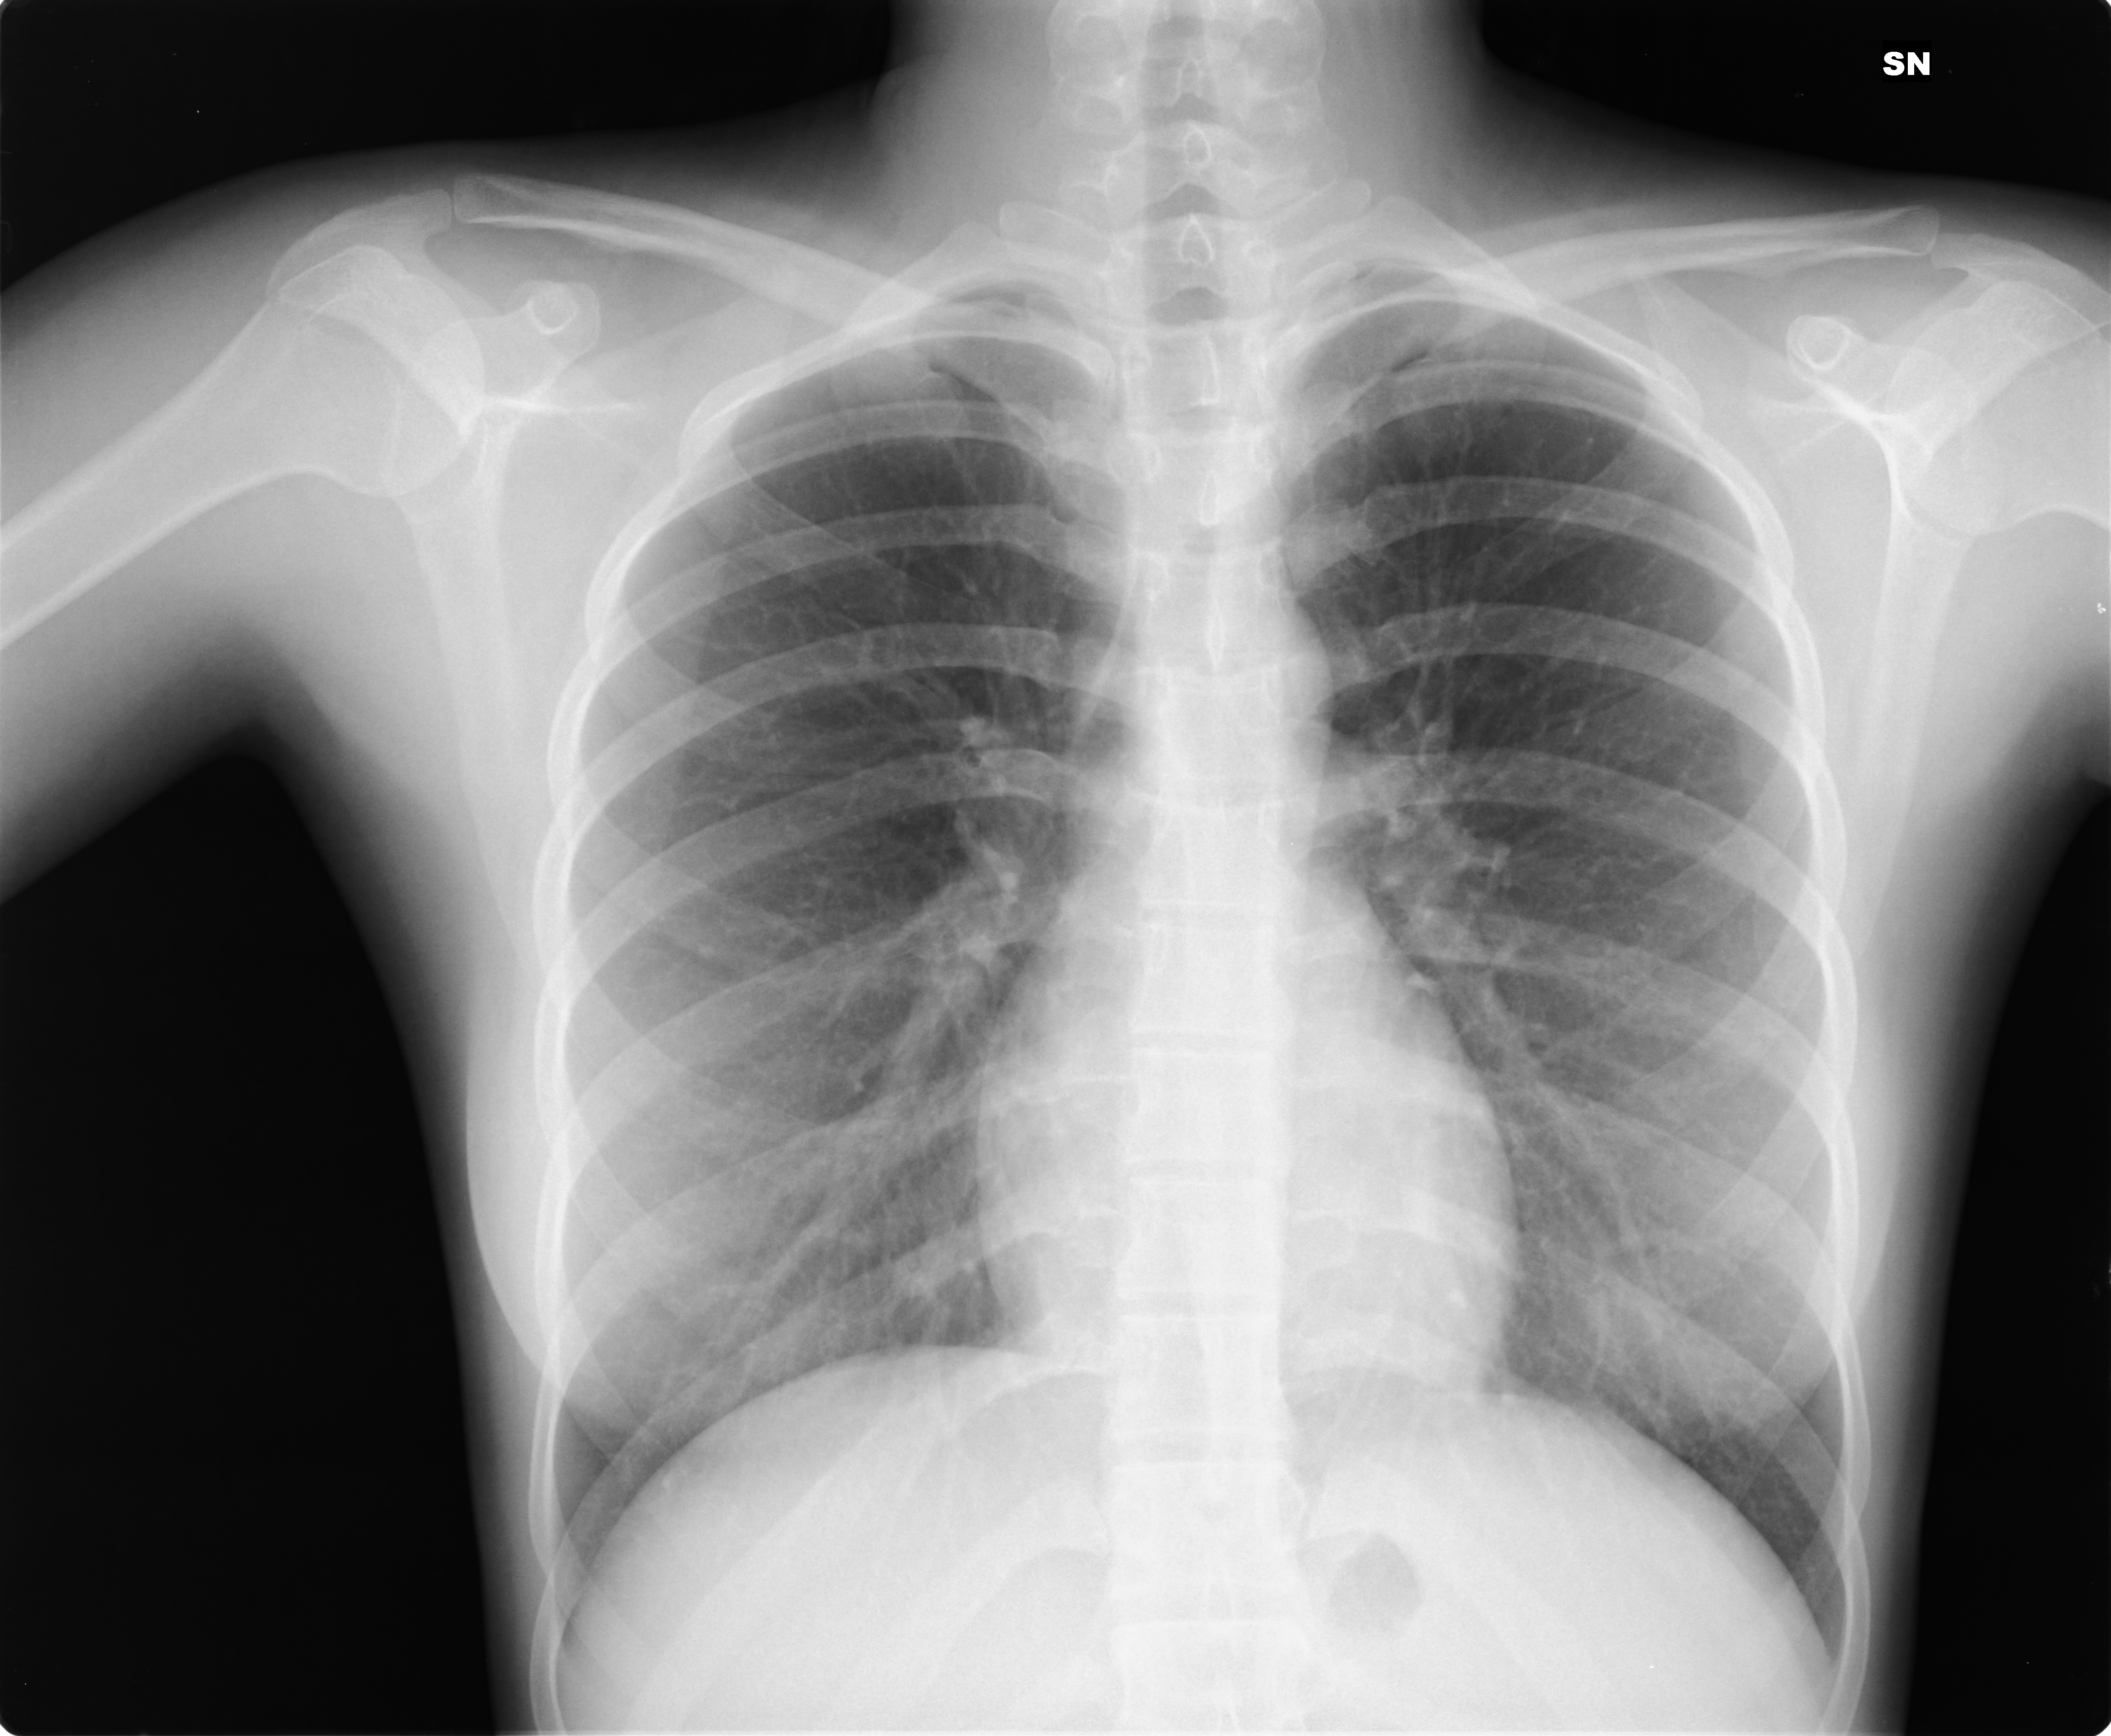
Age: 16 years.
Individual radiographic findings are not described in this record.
{
  "exam": "chest radiograph",
  "sex": "female",
  "covid19_swab": "negative (virus not detected)",
  "radiologist_review": "no apparent lung abnormality"
}